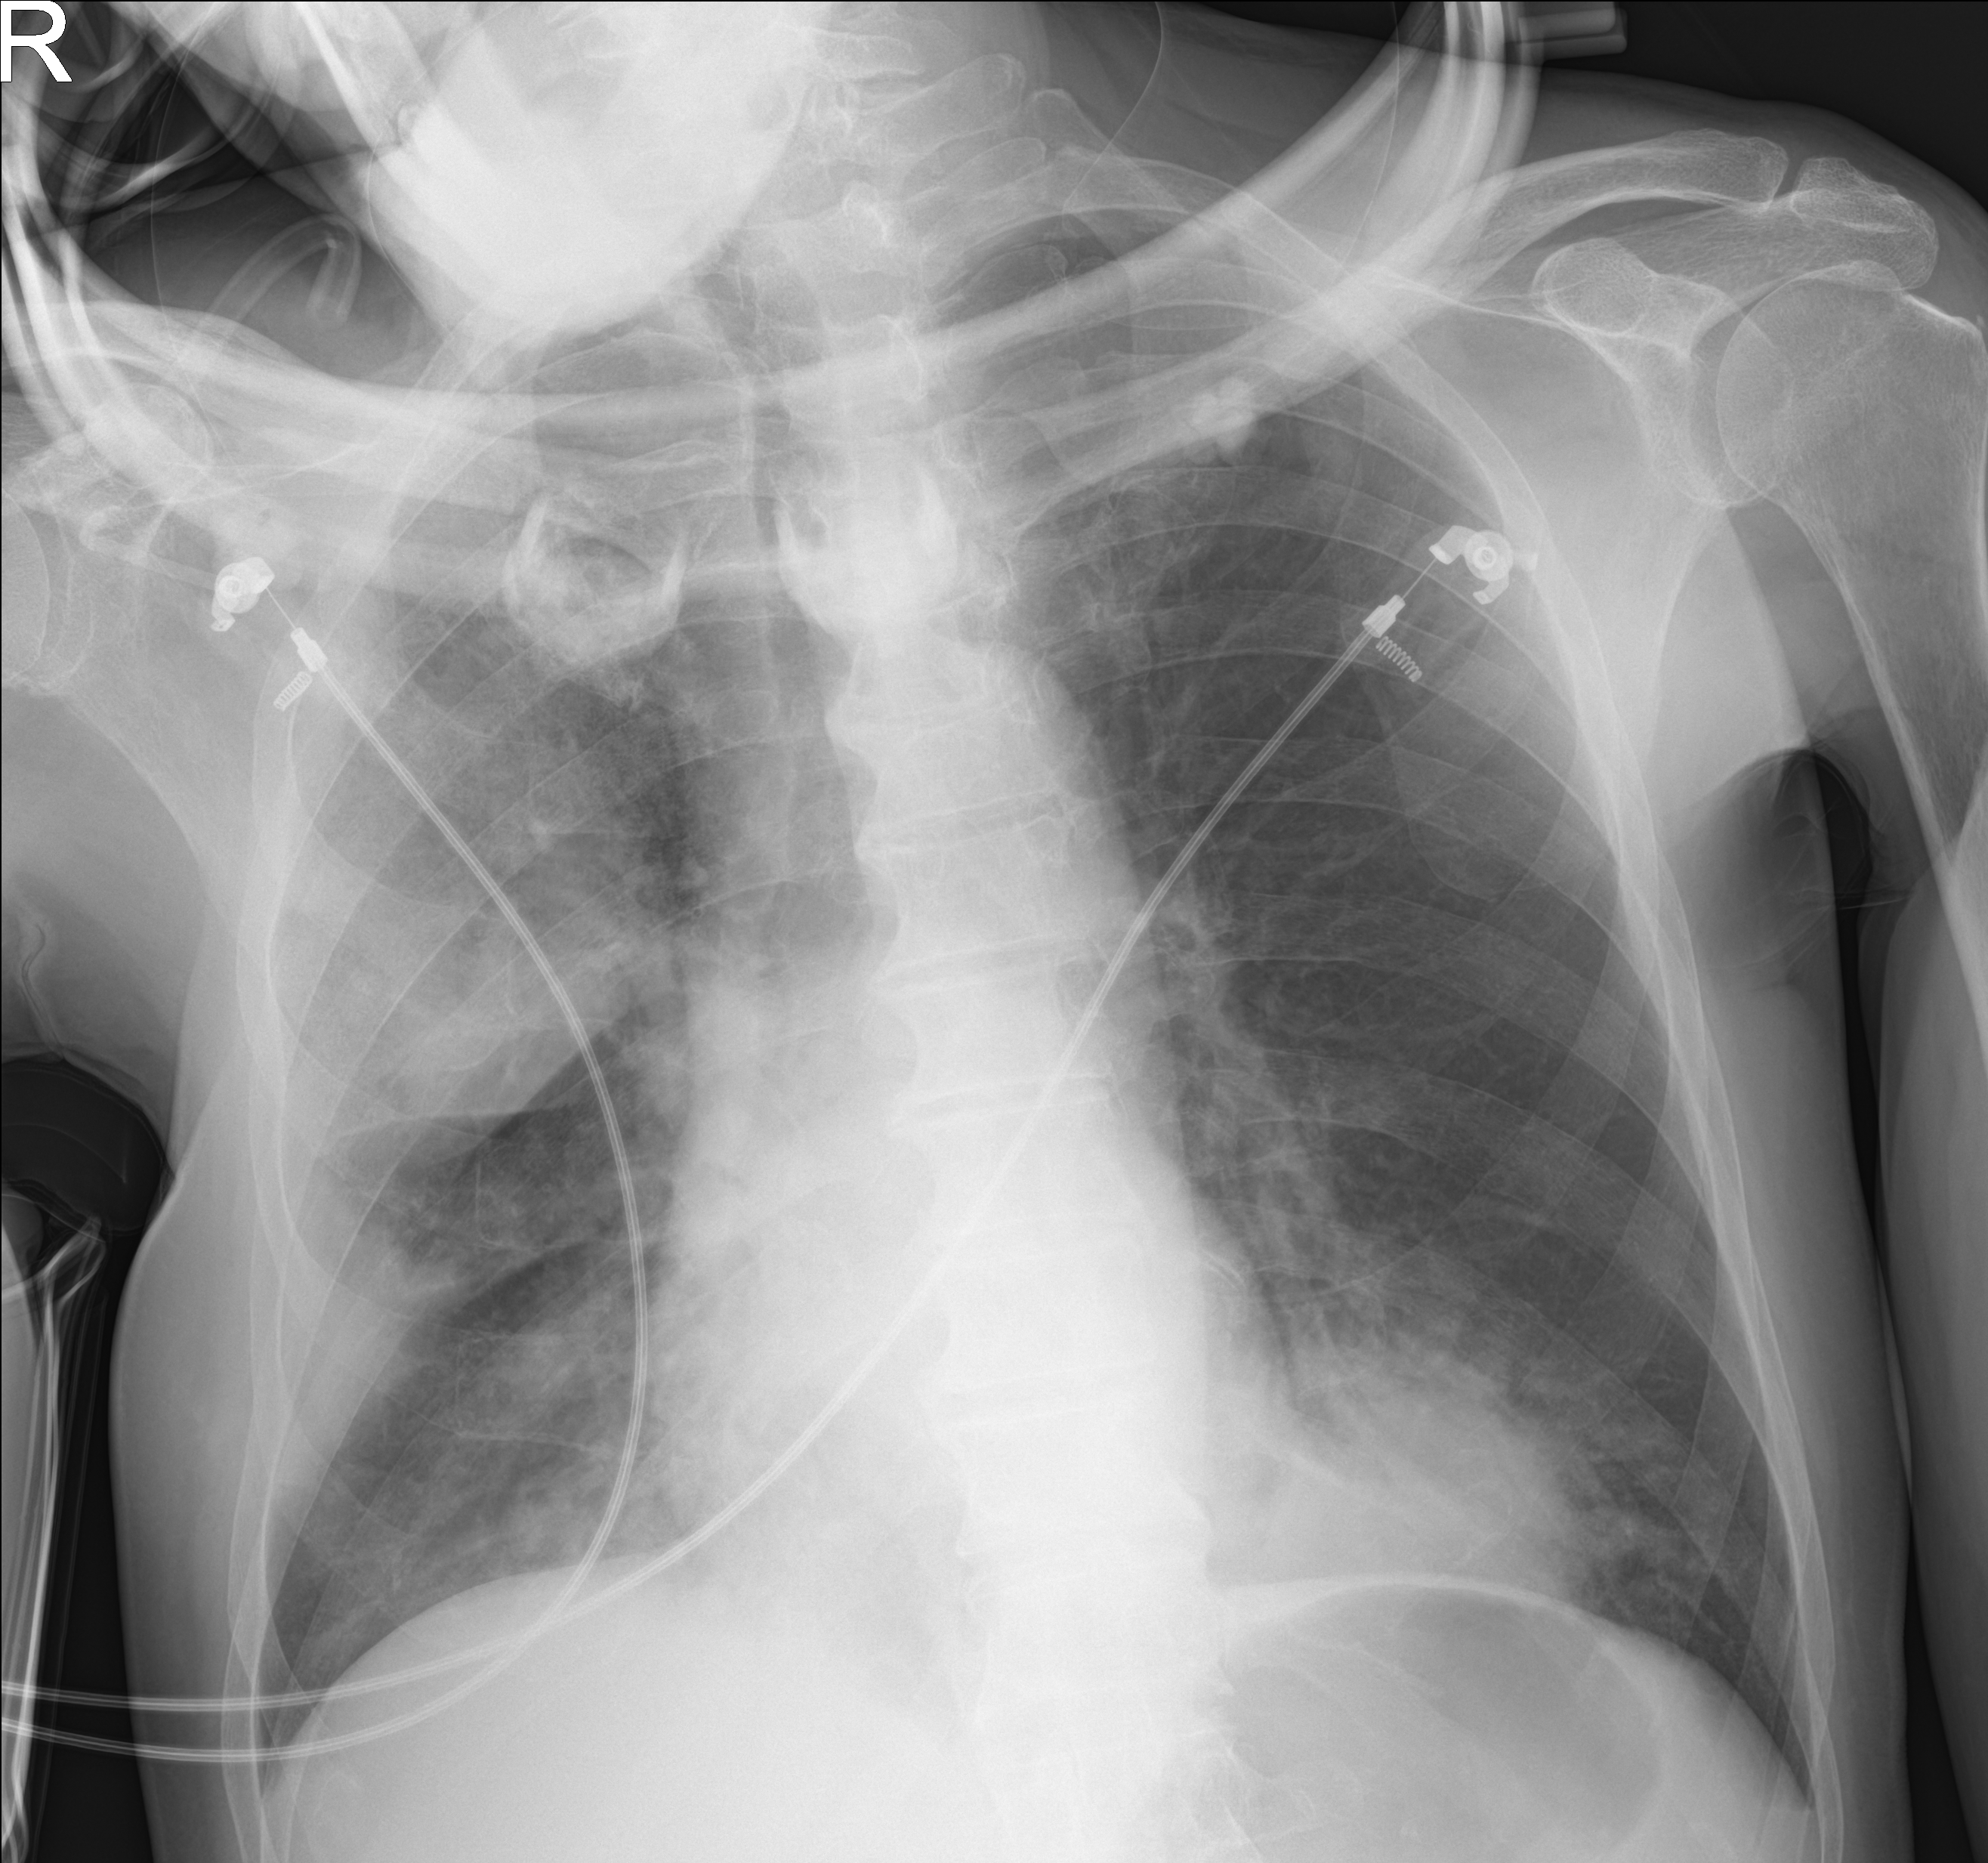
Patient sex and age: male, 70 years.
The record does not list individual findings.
Plain film of the chest, AP view.
The patient tested positive for COVID-19 on a nasopharyngeal swab.